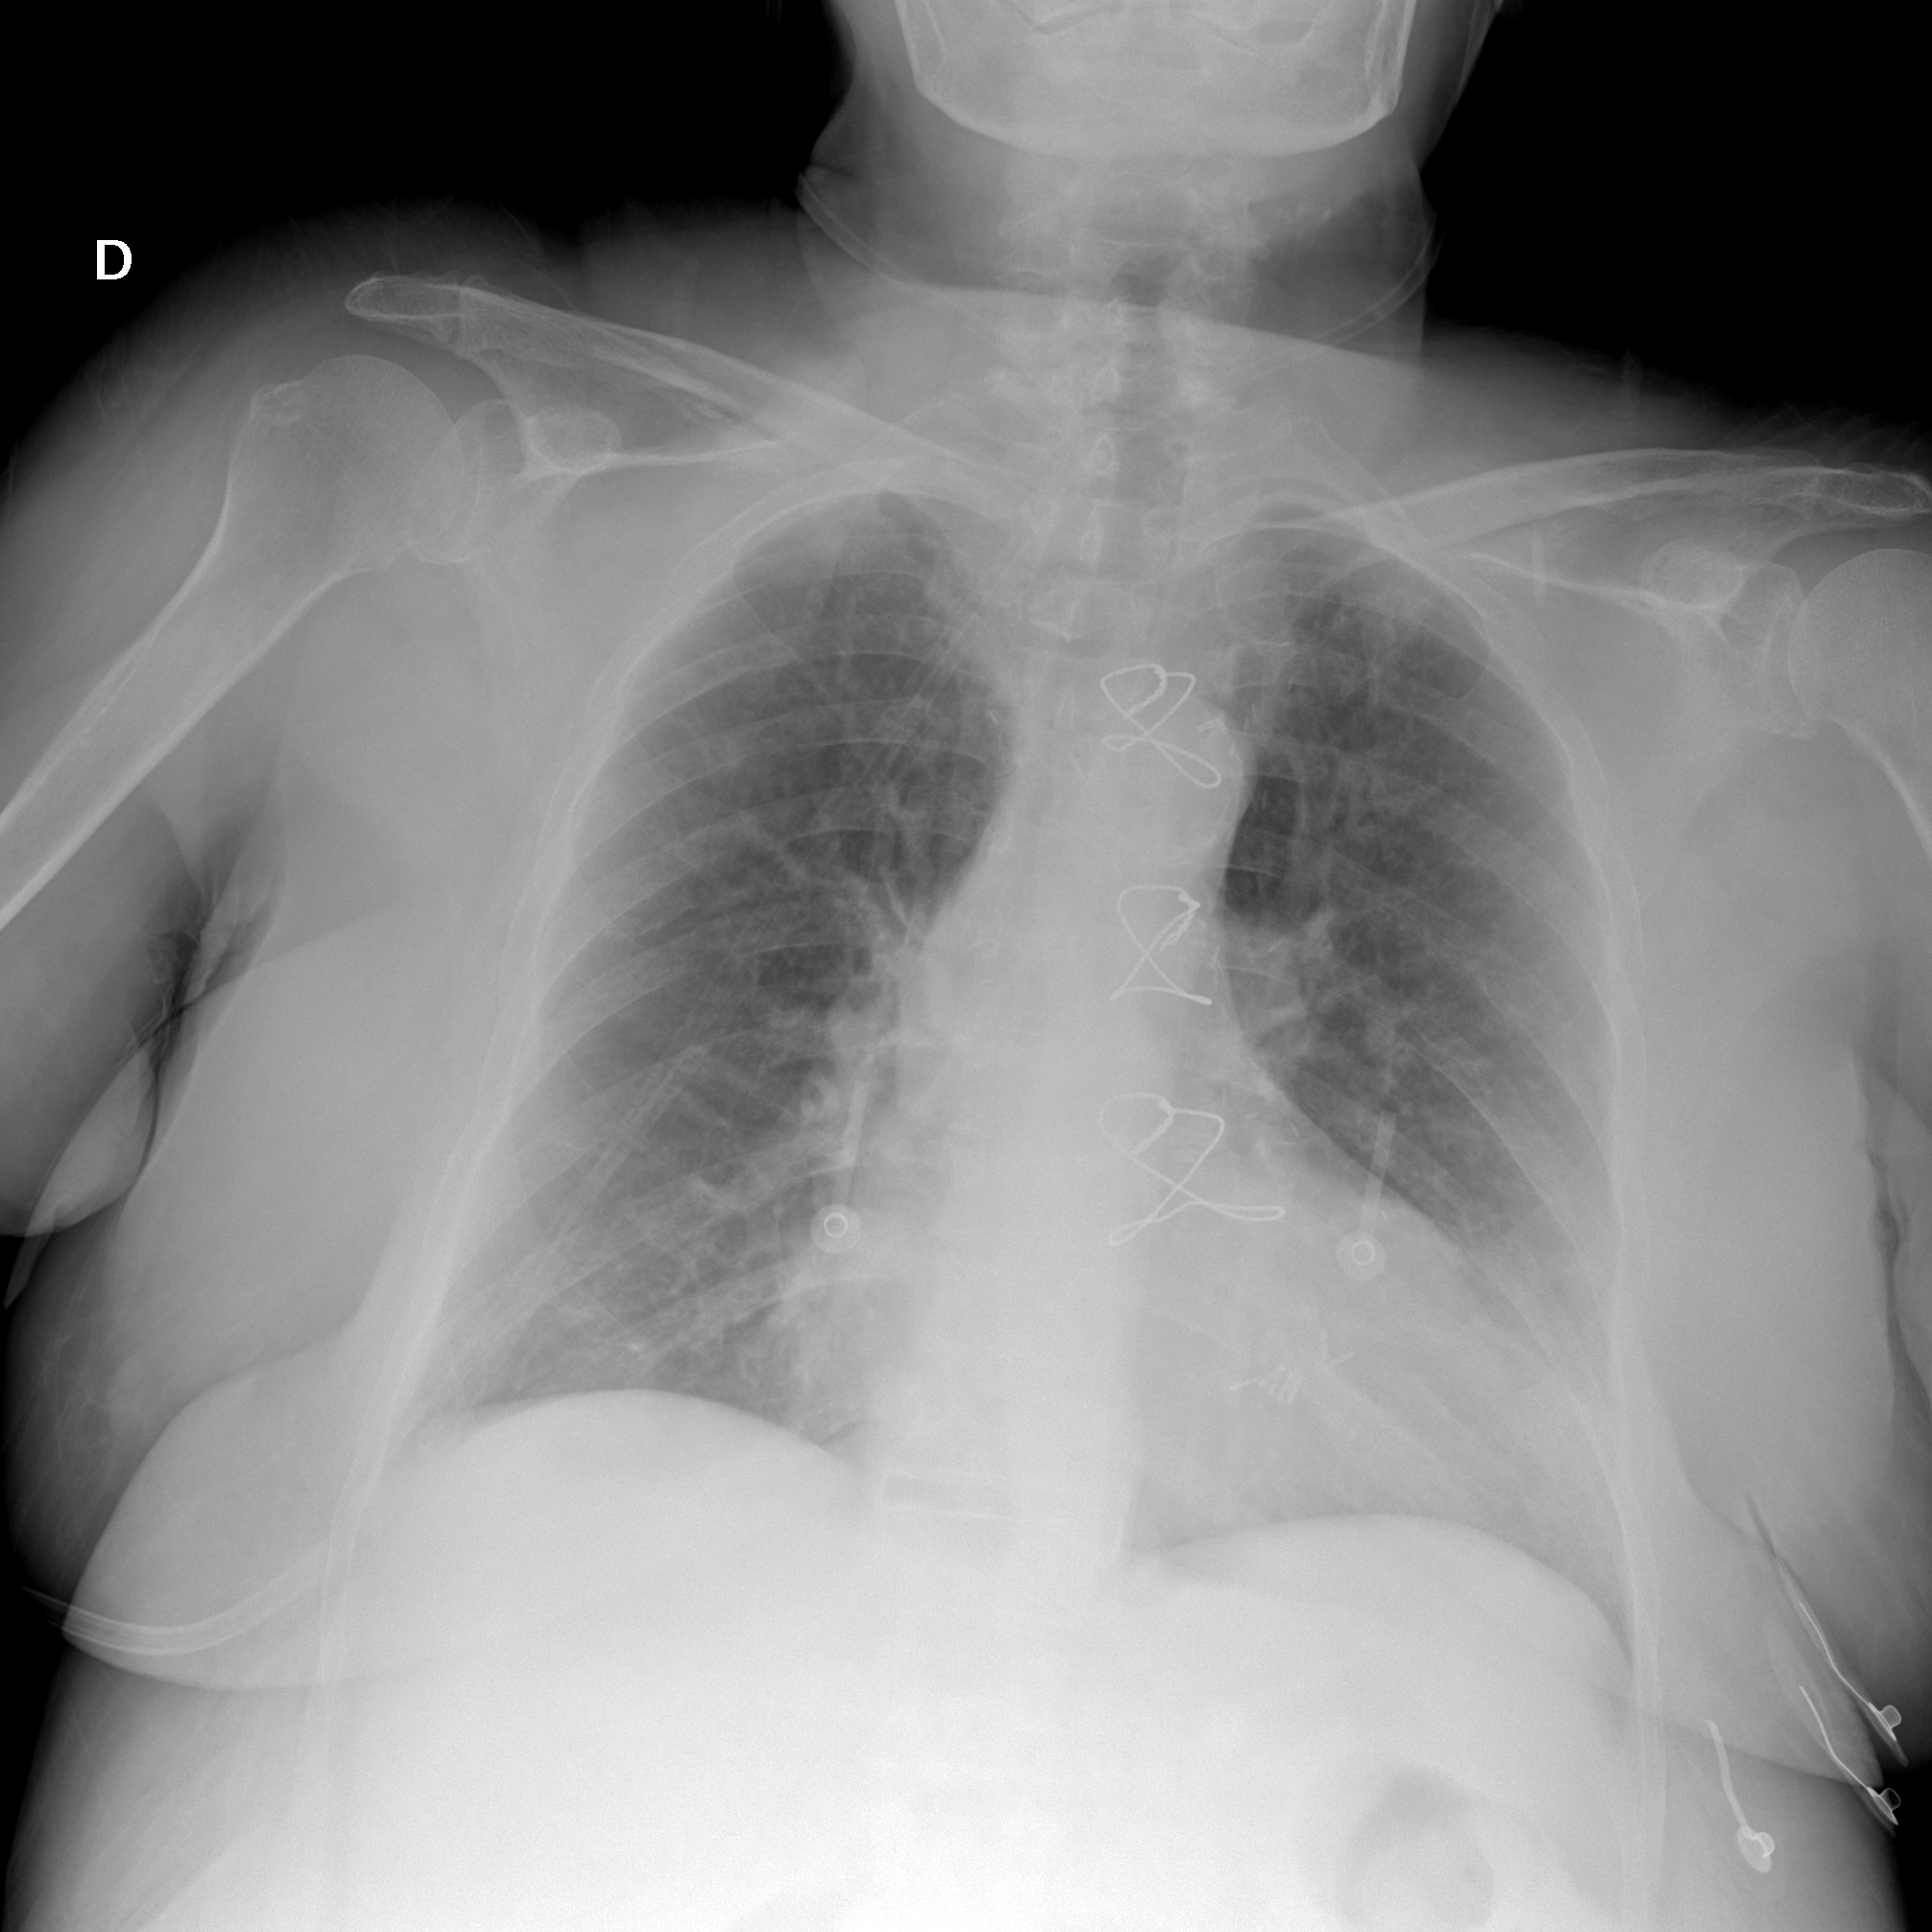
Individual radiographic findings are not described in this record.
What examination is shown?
Radiograph of the thorax, anteroposterior (AP) projection.
Laboratory testing of a nasopharyngeal swab was negative for SARS-CoV-2.
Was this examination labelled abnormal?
Yes. The examination was labelled abnormal.